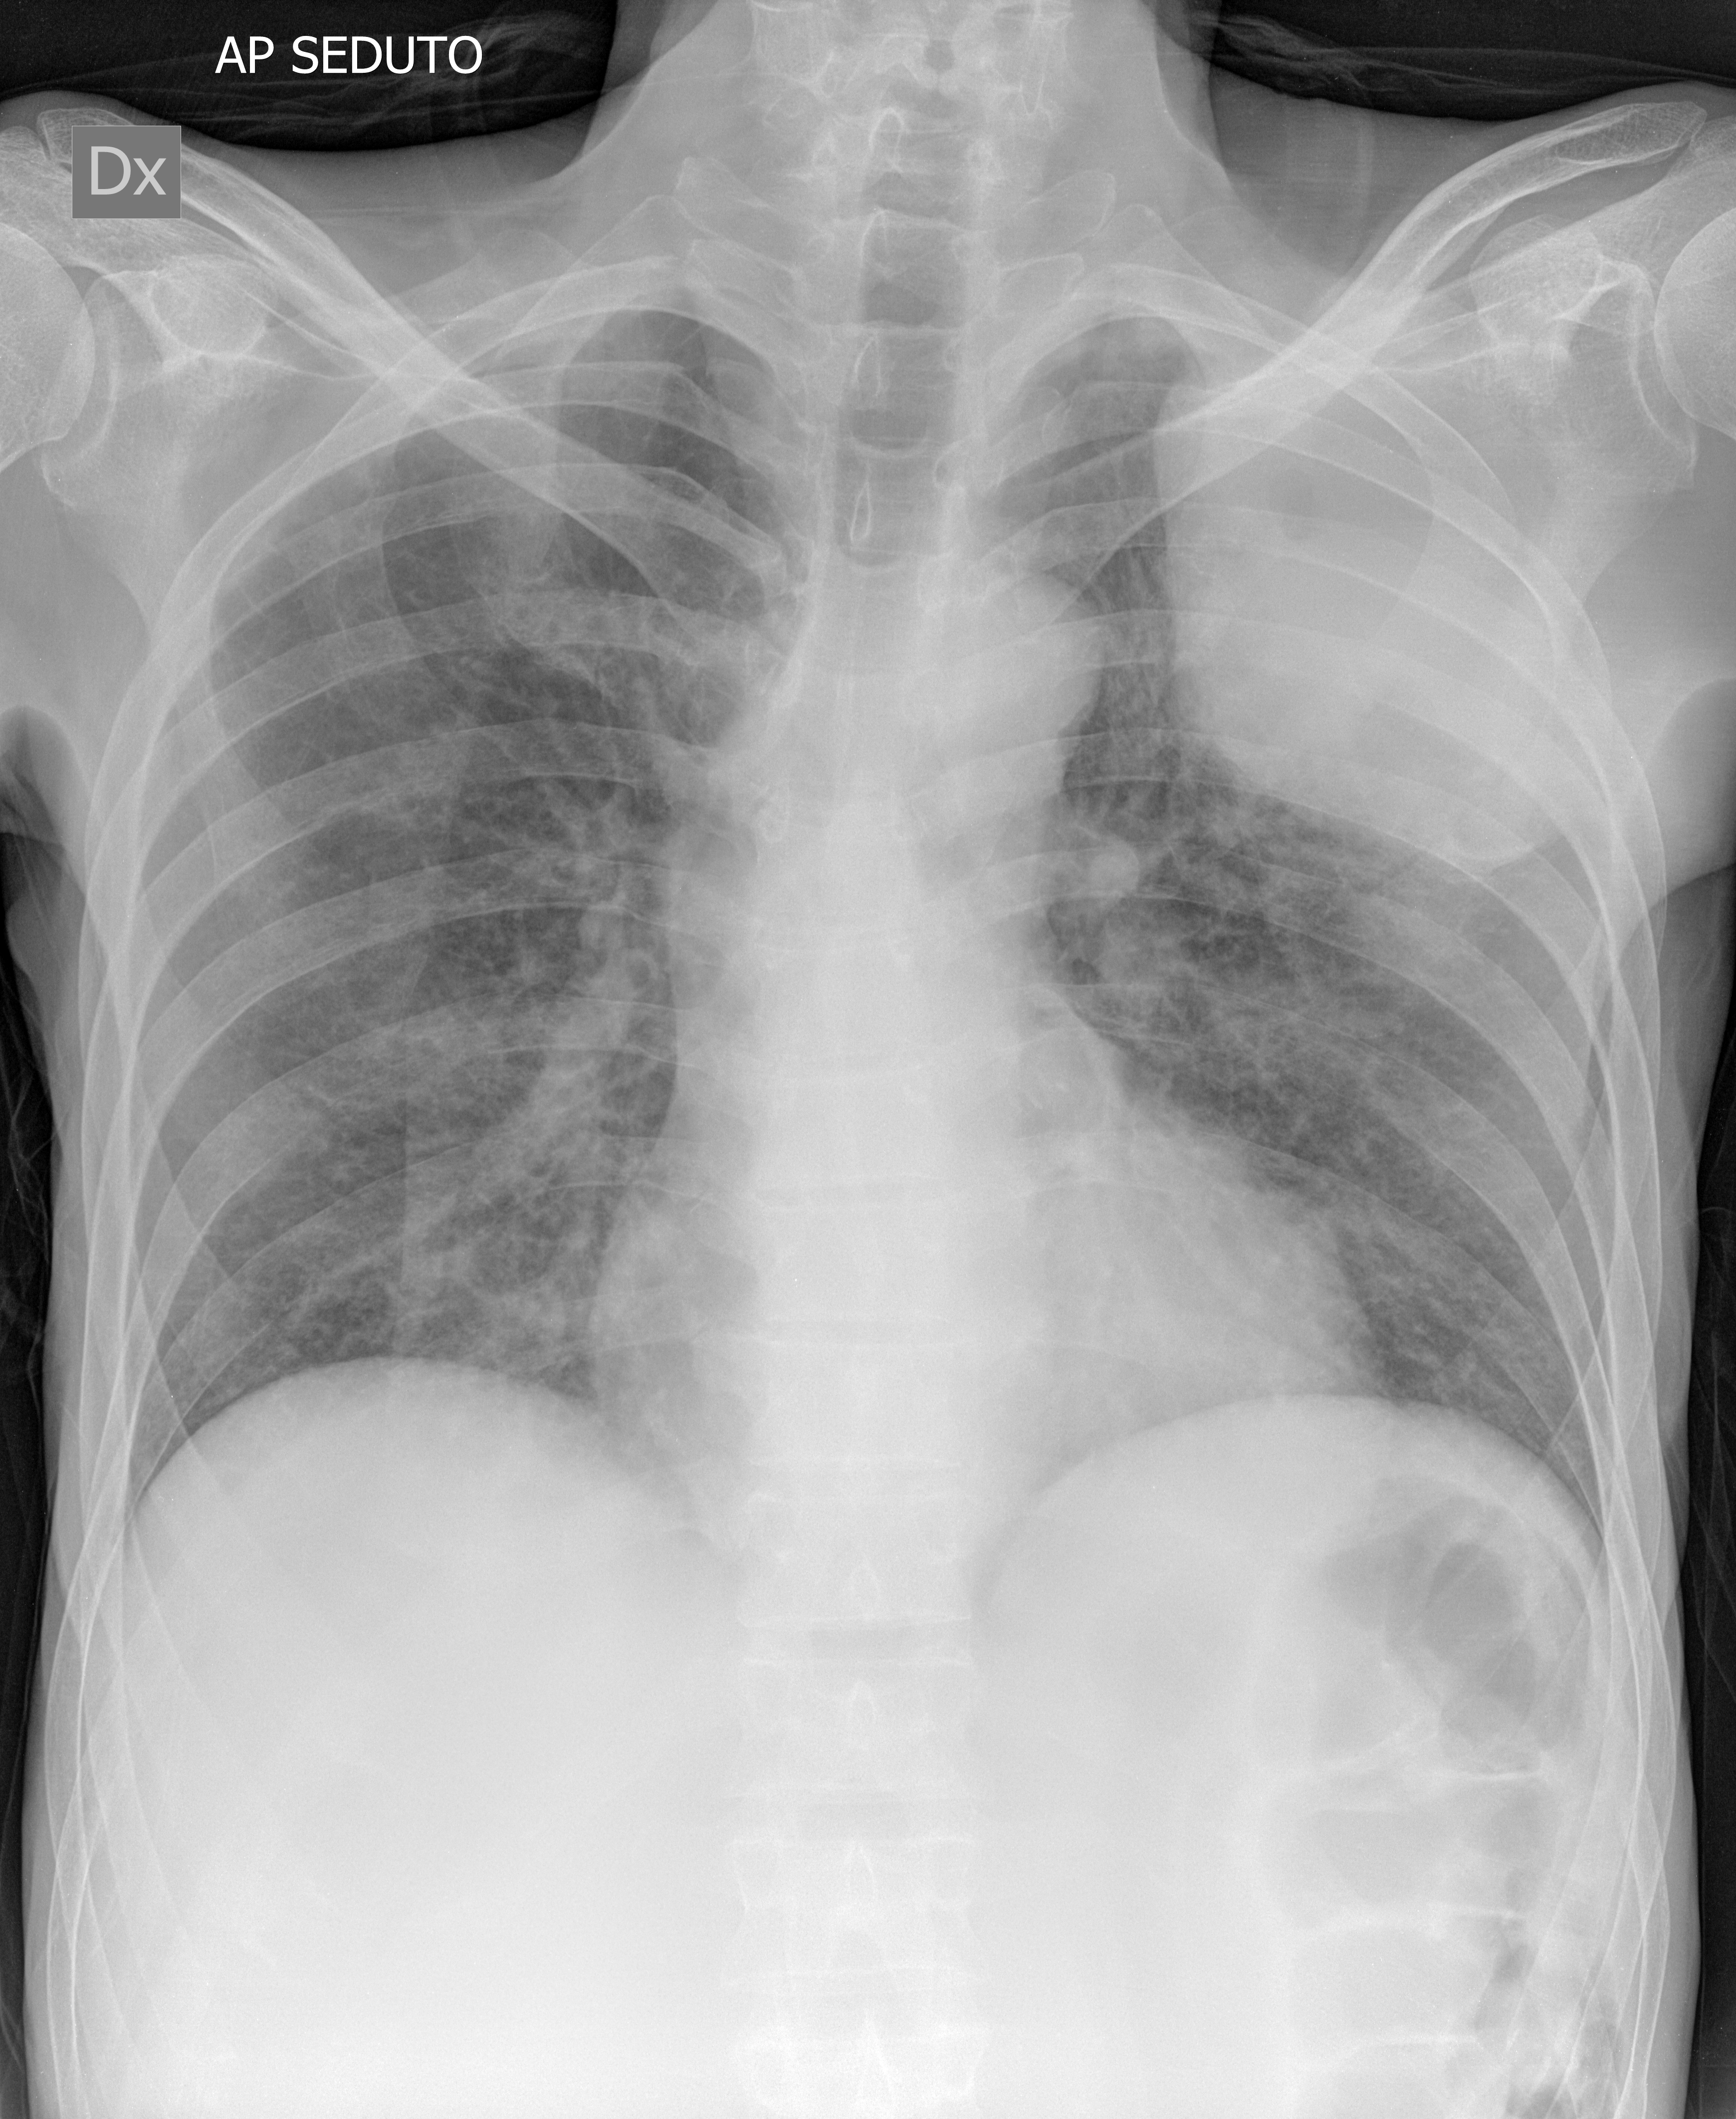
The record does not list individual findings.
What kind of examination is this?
Chest radiograph, AP view.
The patient's COVID-19 swab test came back positive.